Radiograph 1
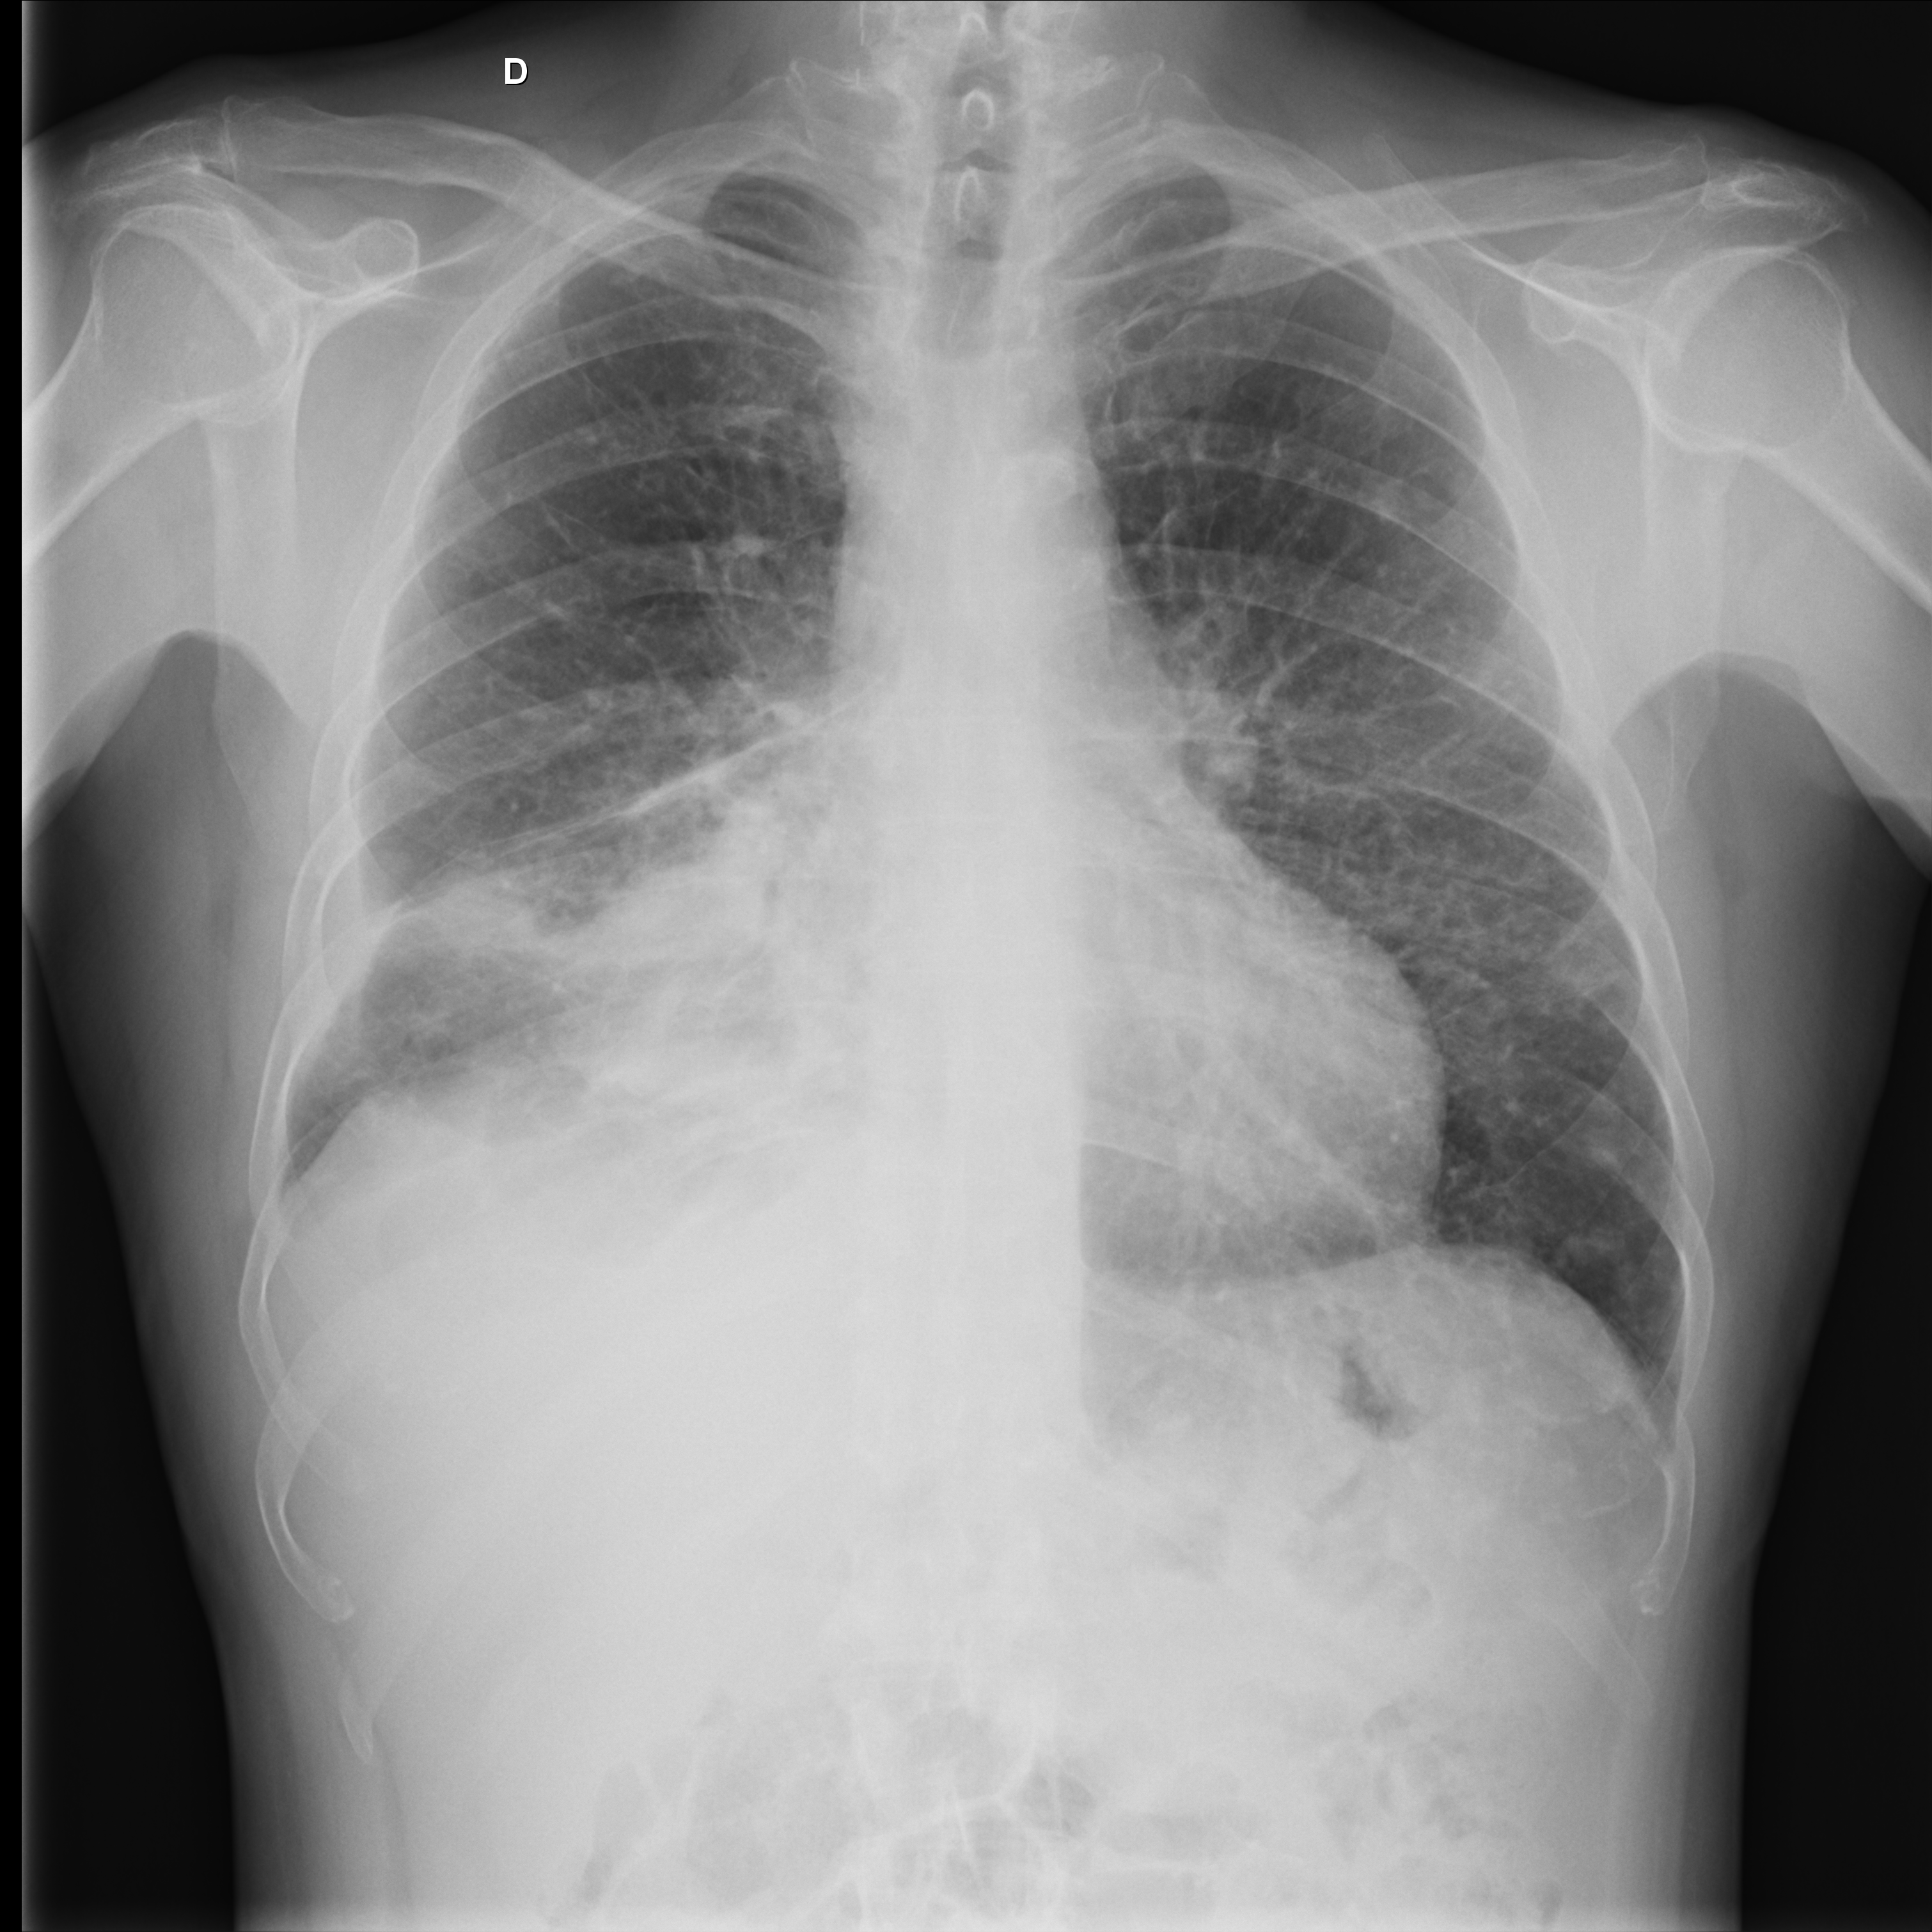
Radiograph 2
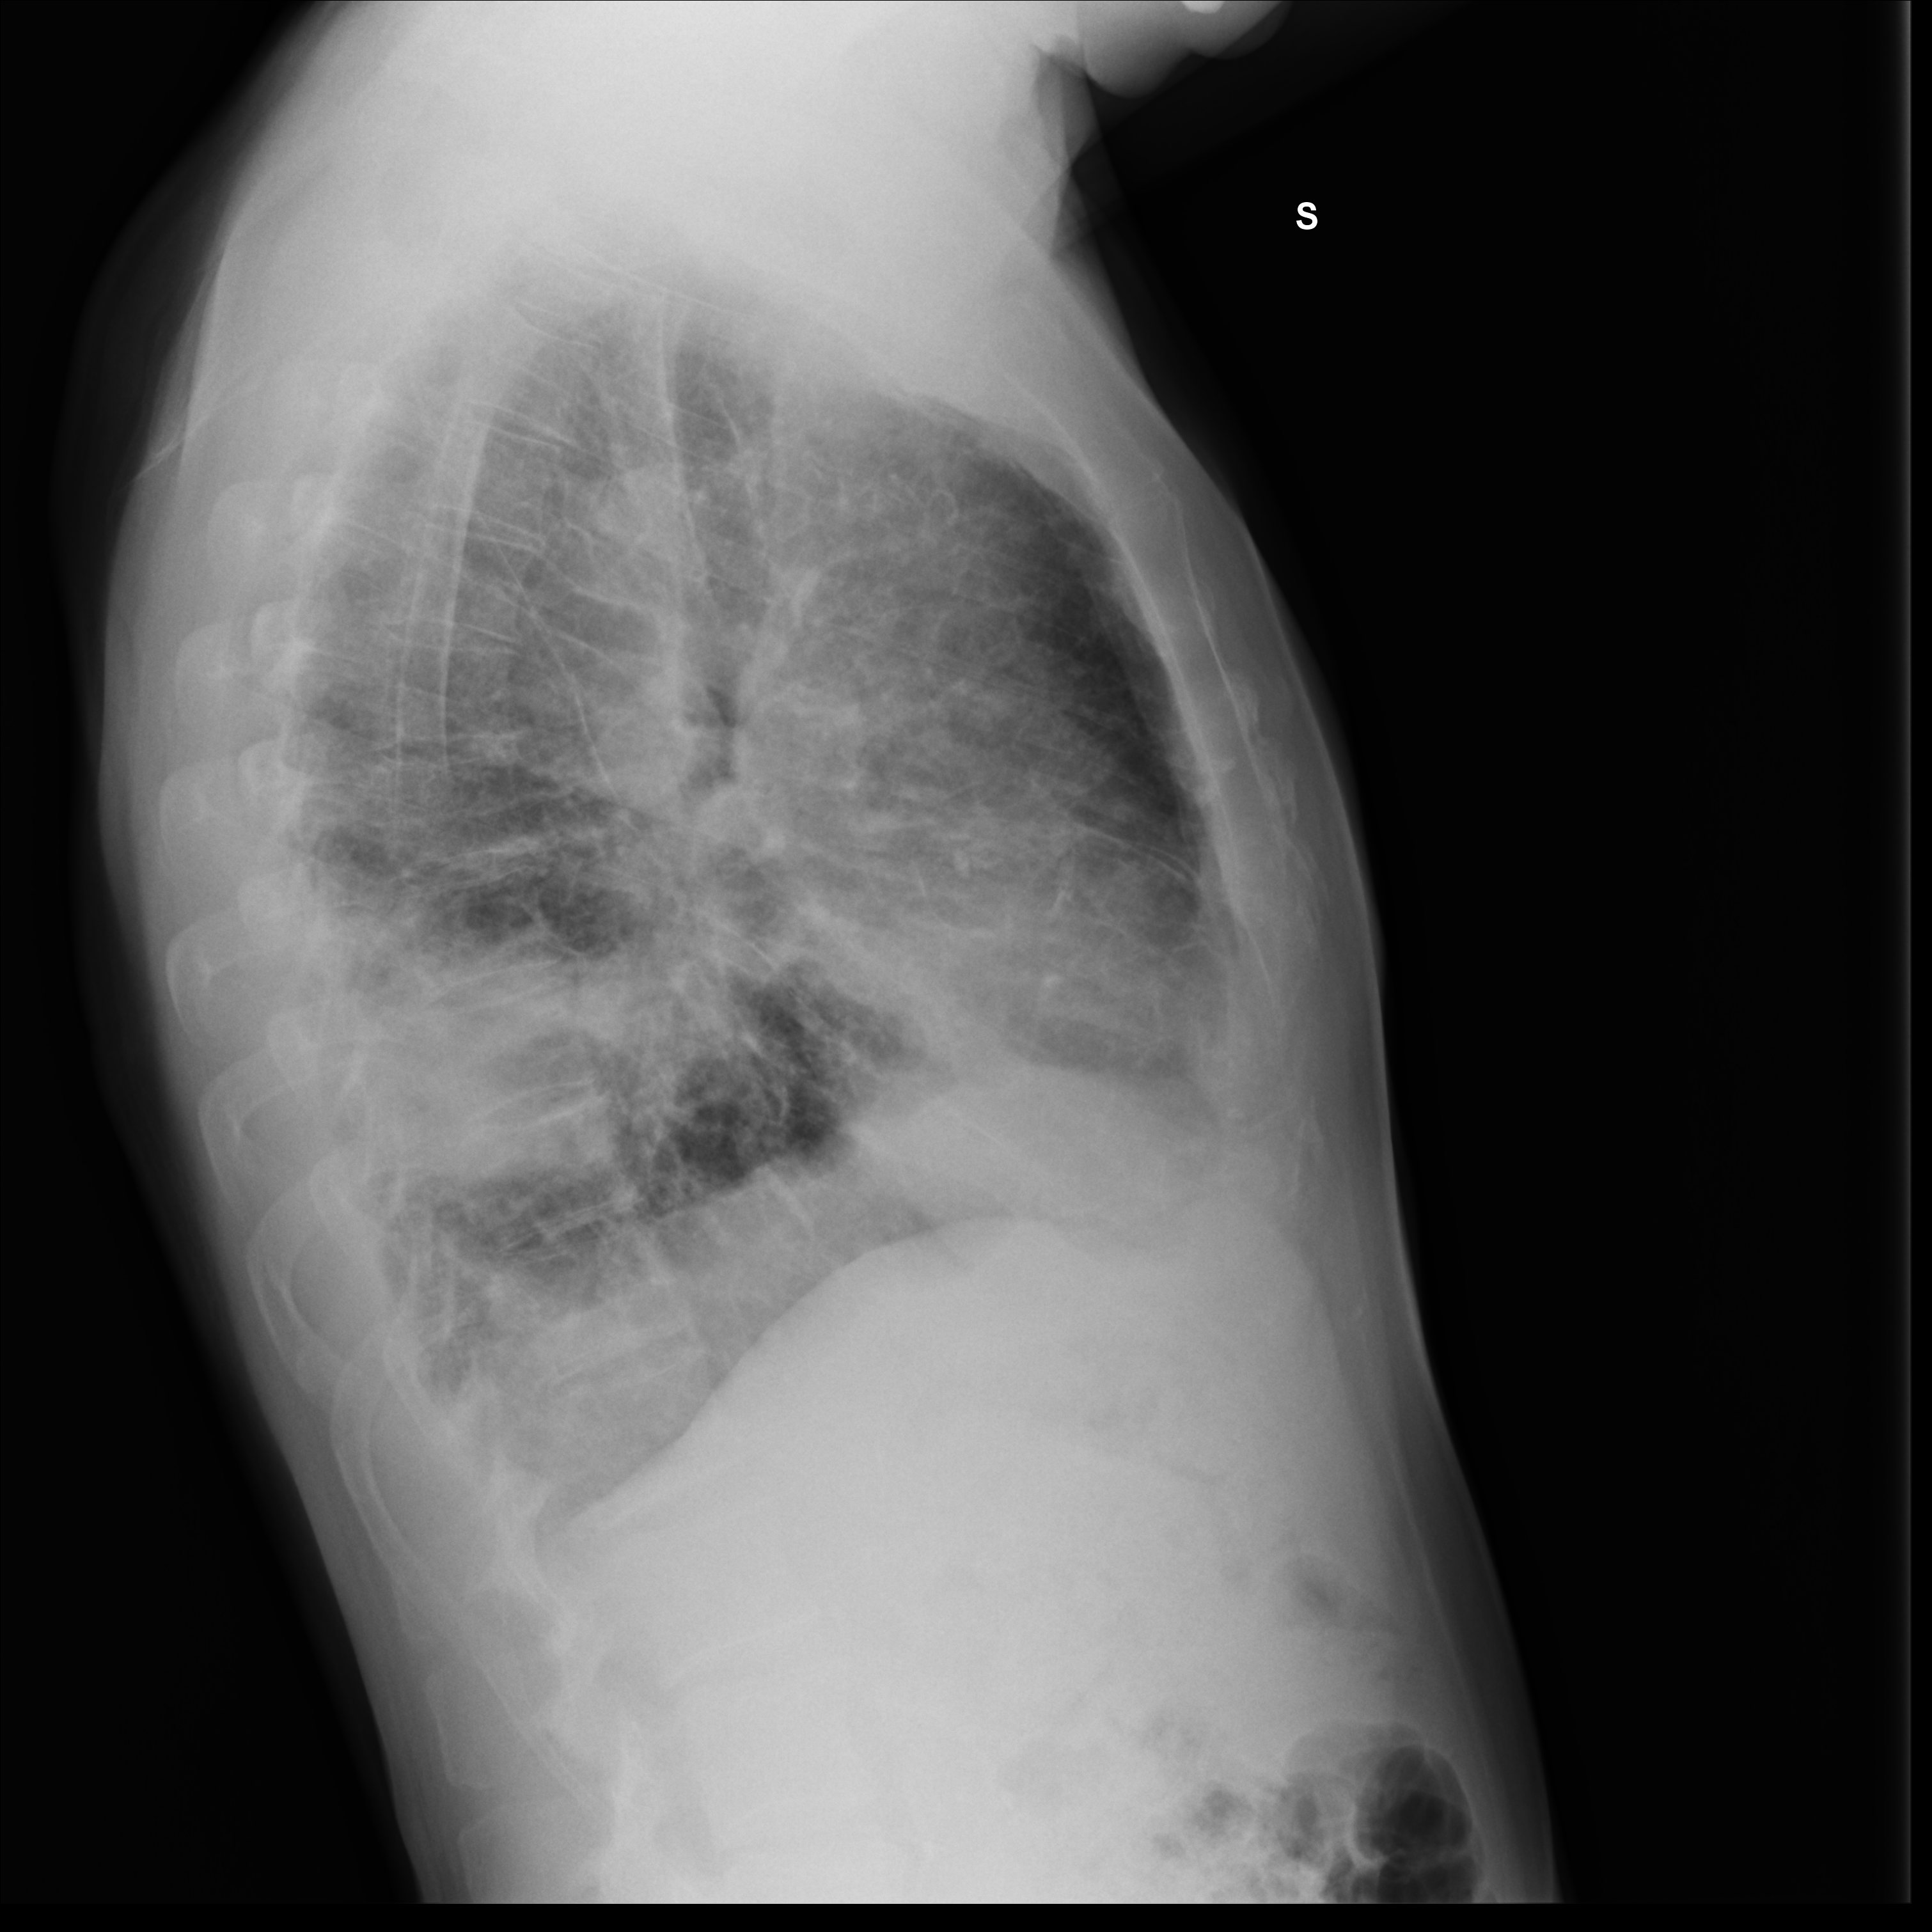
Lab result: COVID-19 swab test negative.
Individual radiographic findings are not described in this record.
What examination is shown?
Chest radiographs from one examination: PA (Radiograph 1), lateral (Radiograph 2).
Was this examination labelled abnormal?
Yes. An abnormal finding was recorded.